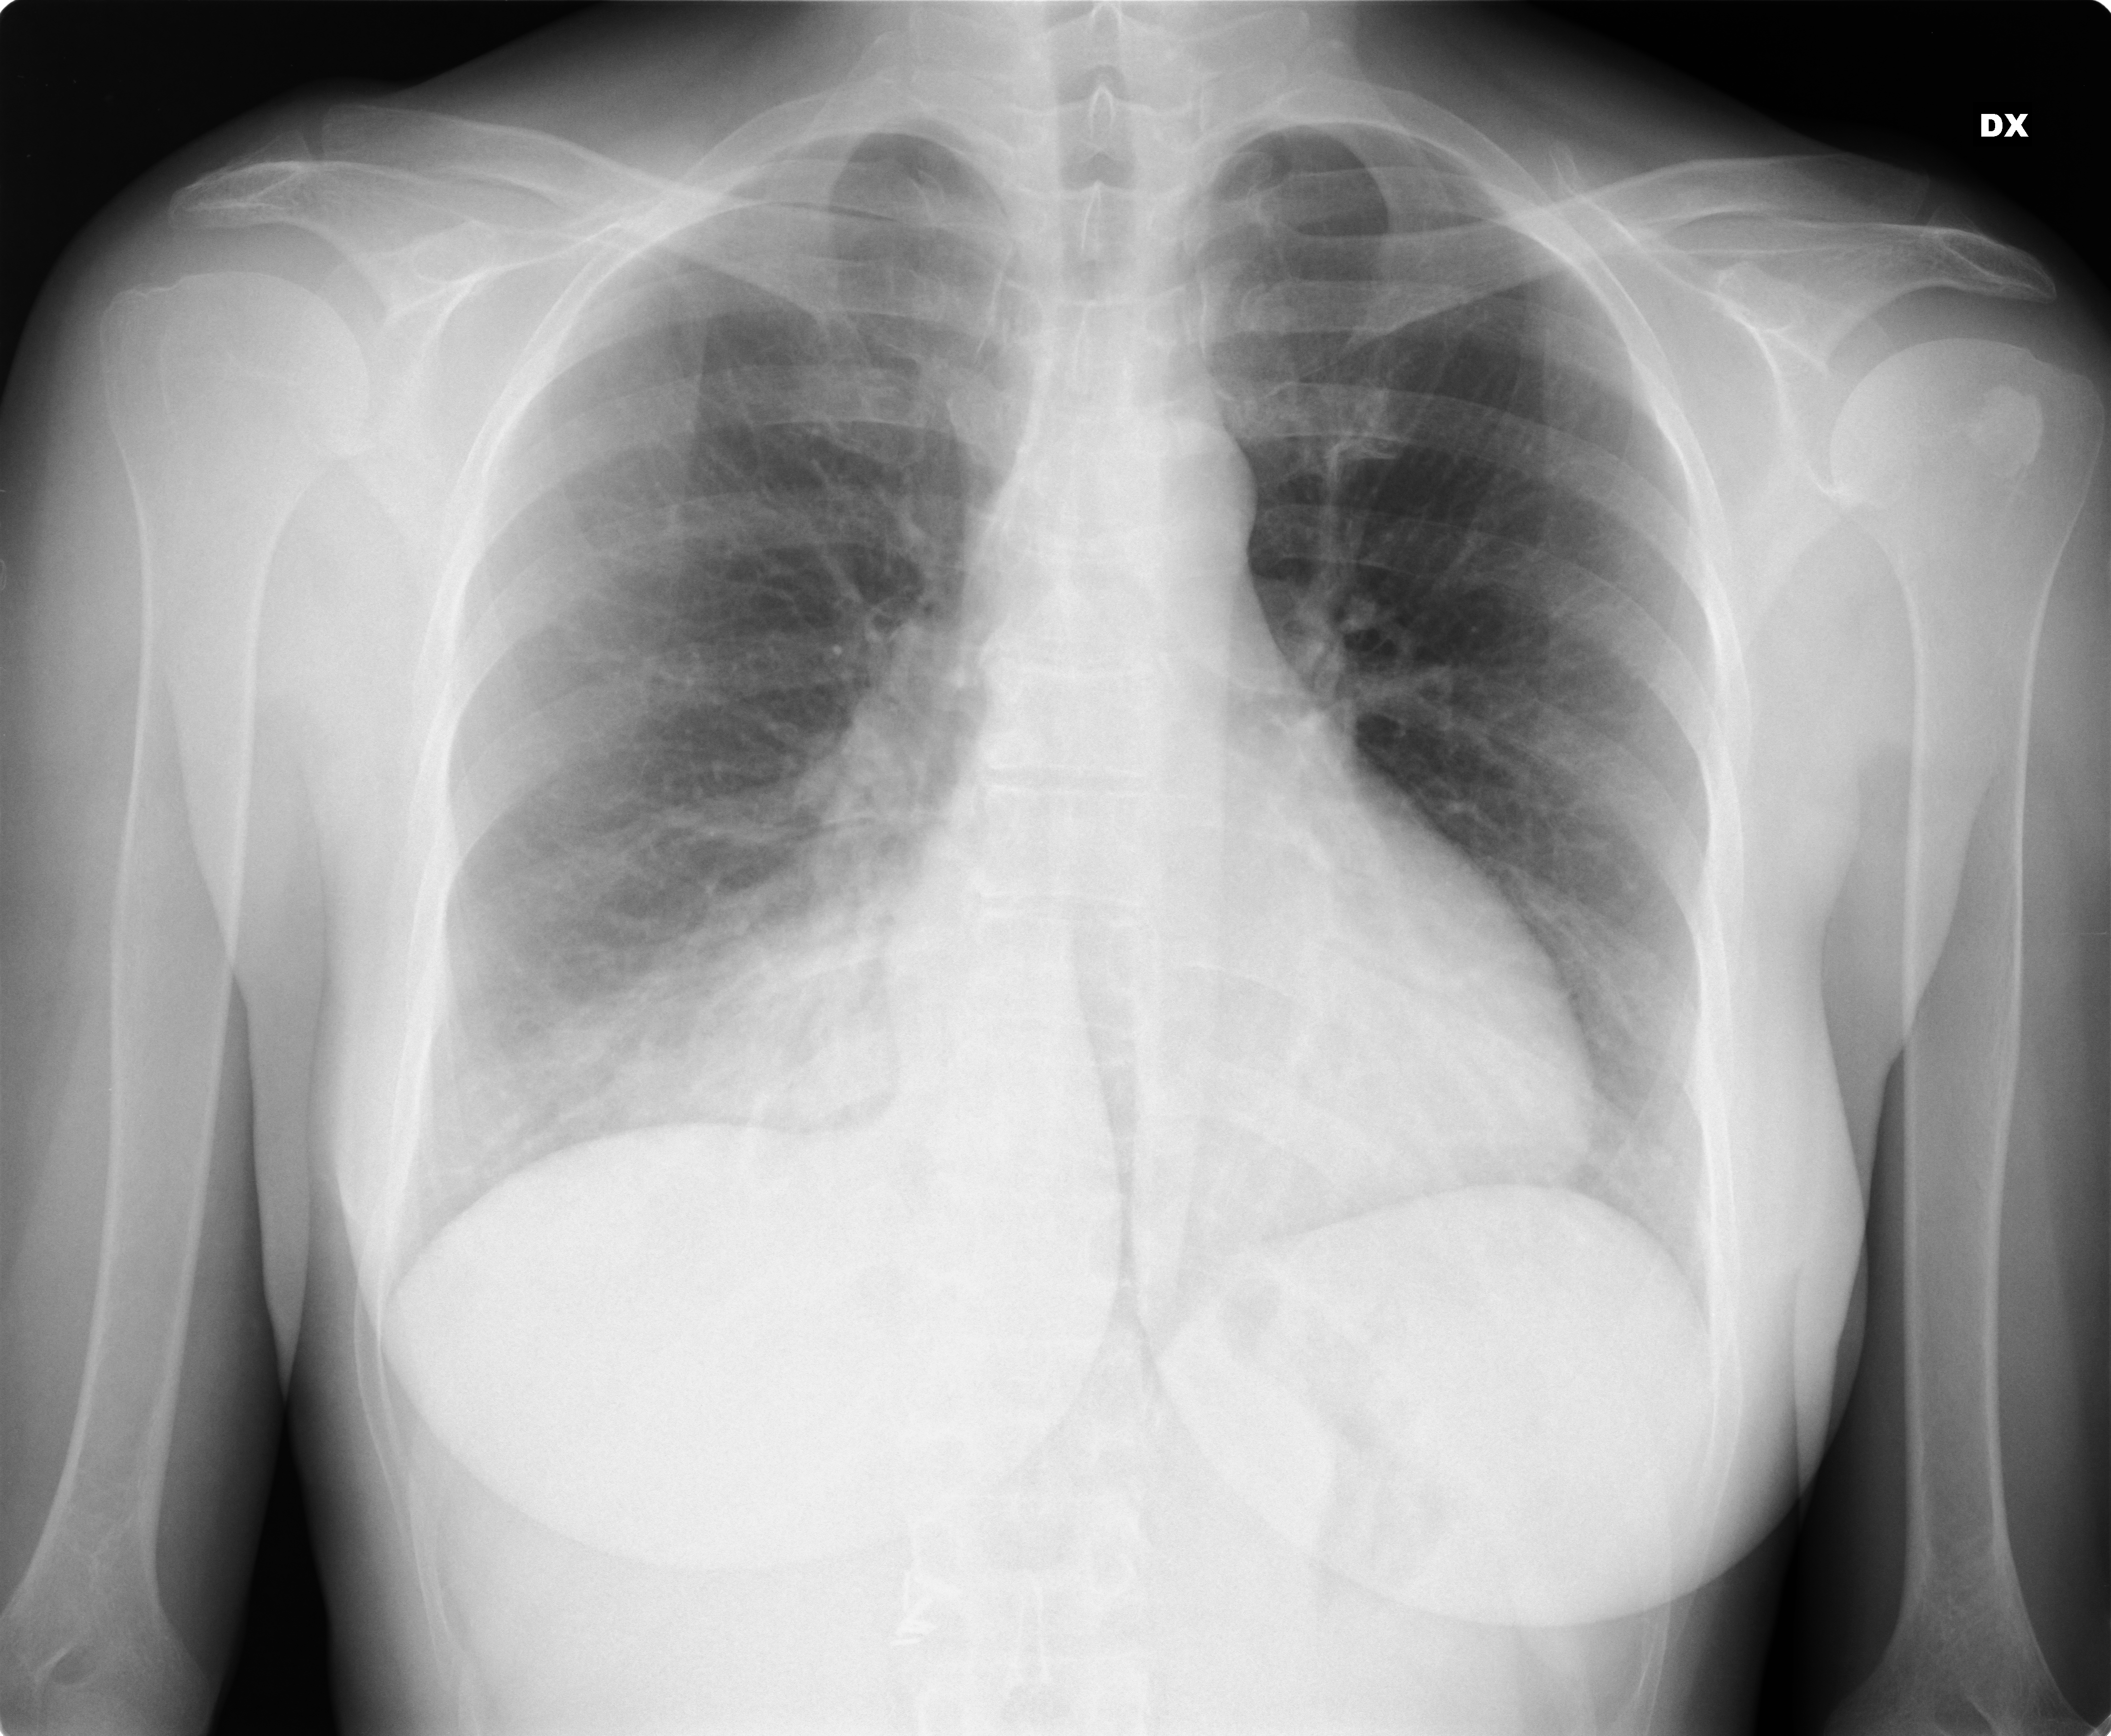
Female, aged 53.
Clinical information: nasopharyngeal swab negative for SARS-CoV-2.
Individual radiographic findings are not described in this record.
Chest radiograph.
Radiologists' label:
Abnormal (finding recorded).